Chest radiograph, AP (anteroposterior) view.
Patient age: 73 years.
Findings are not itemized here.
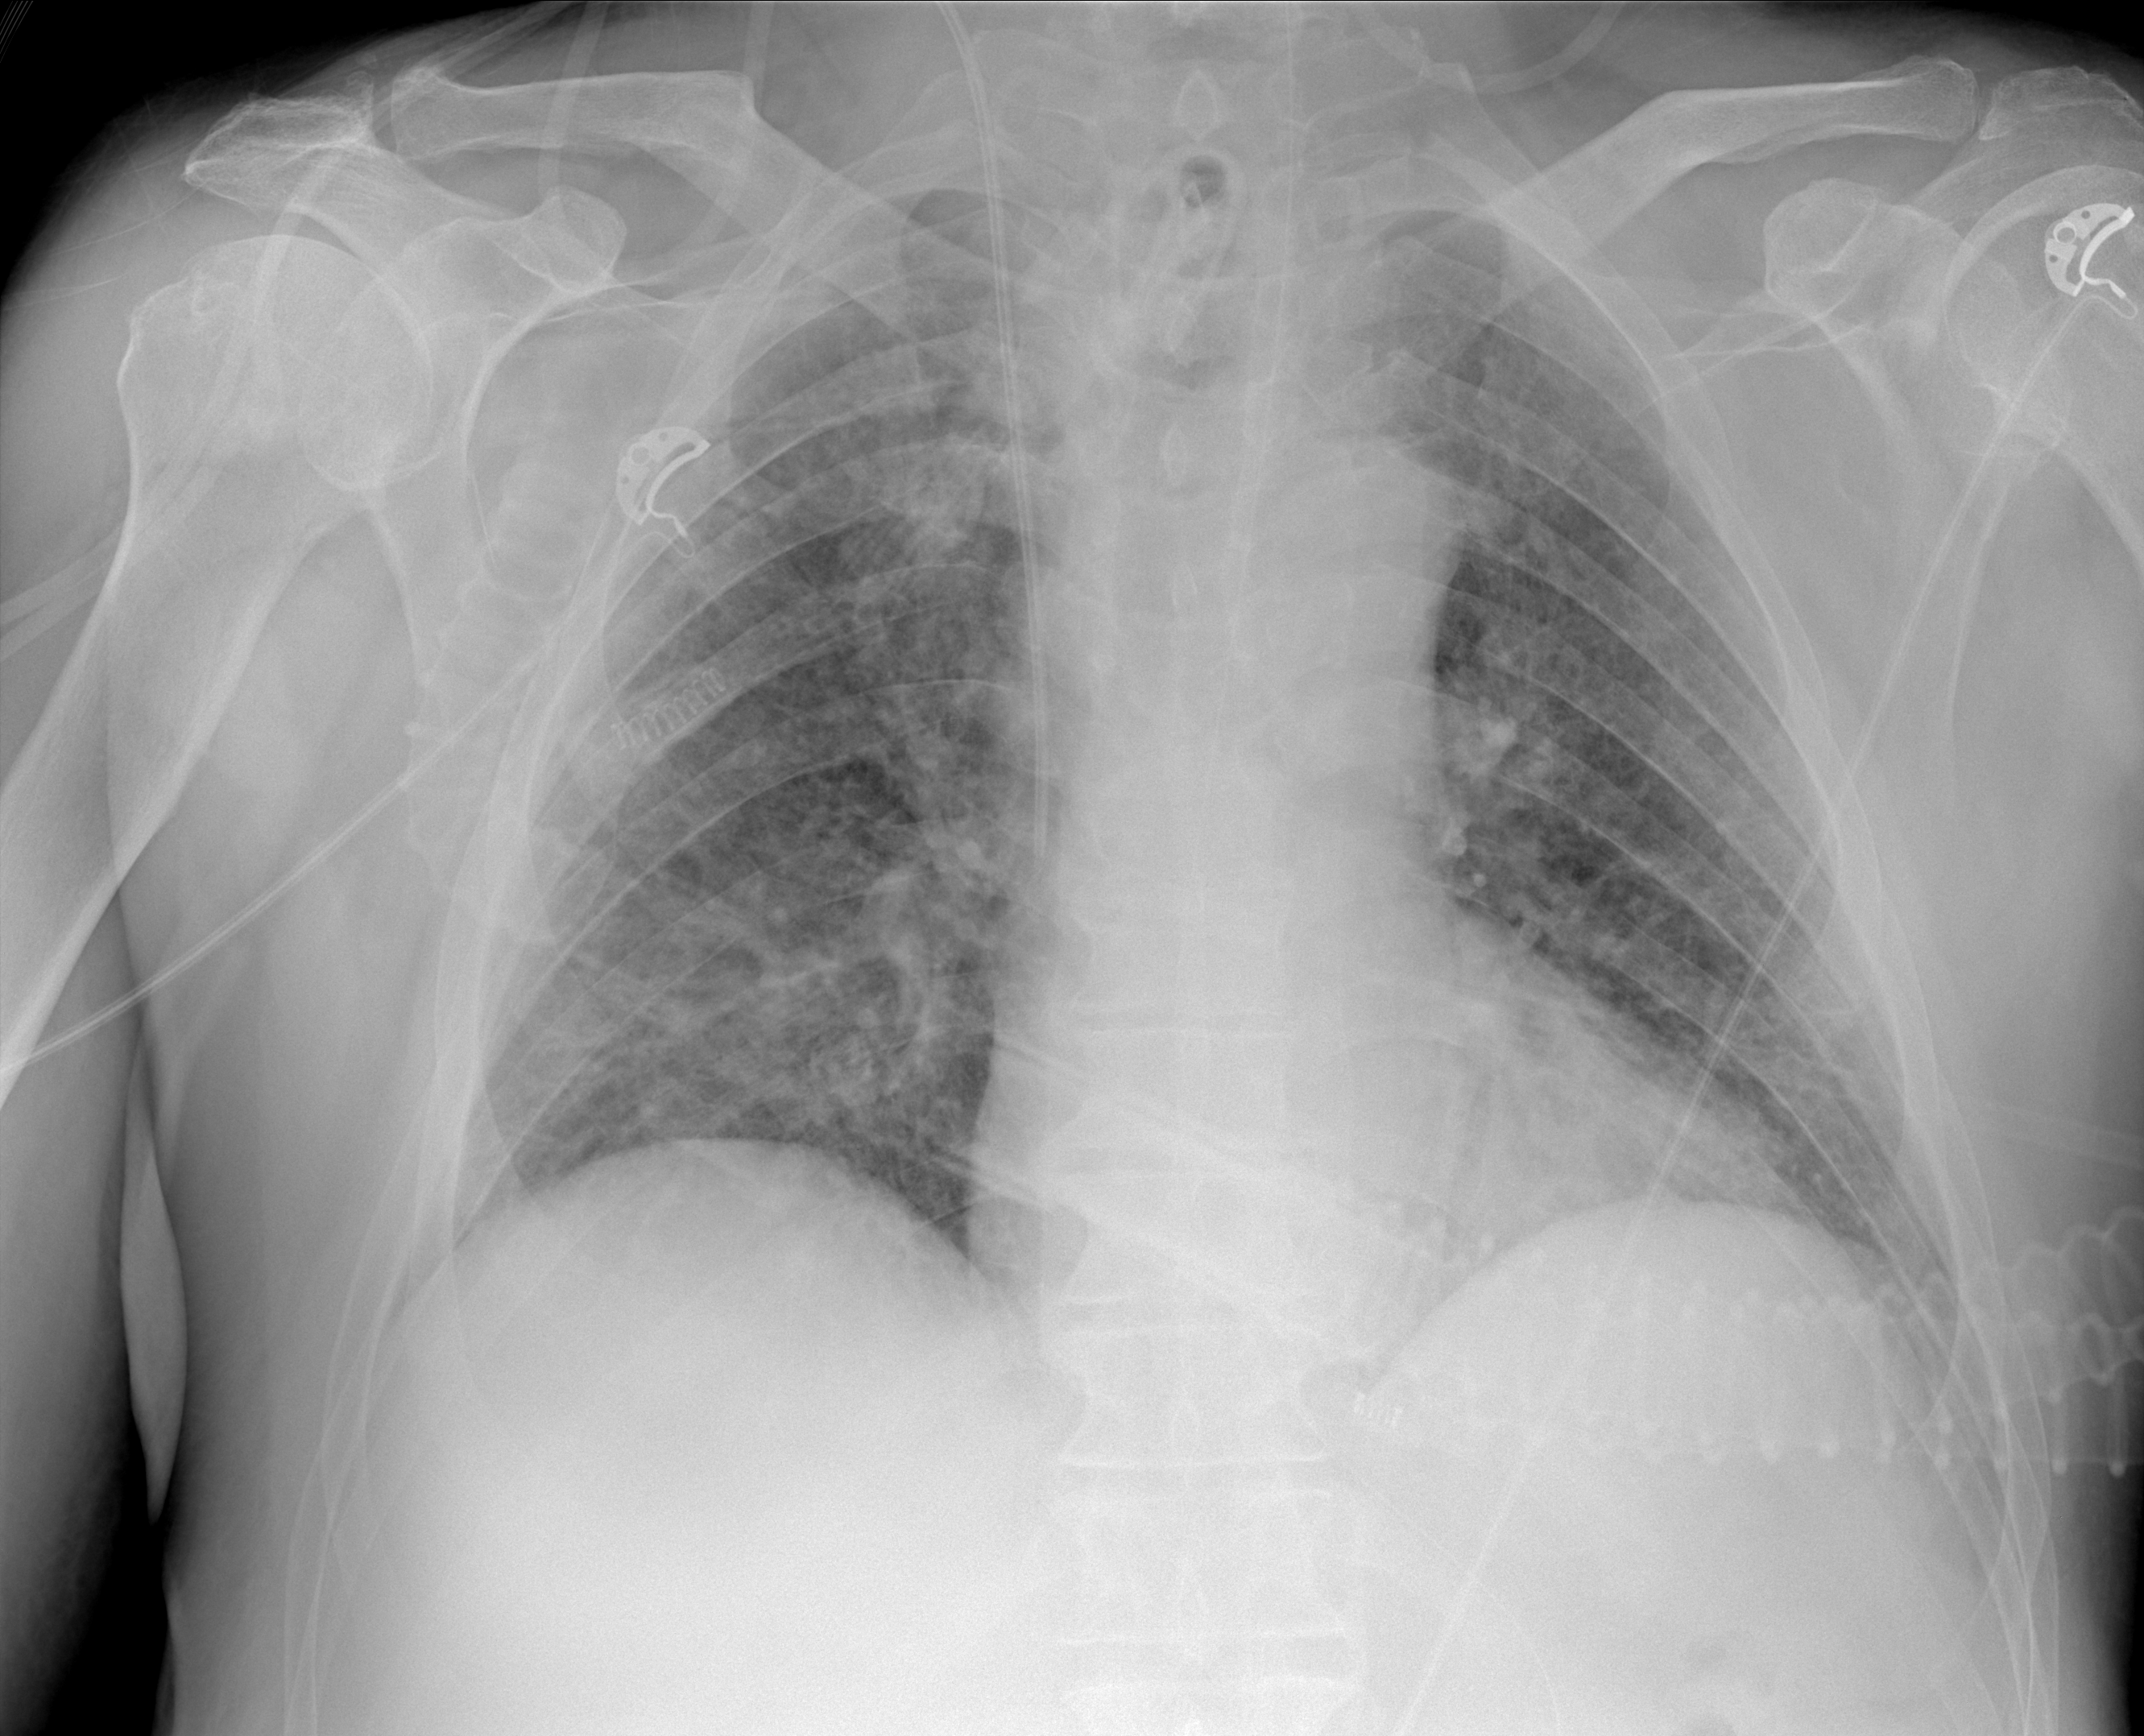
Sex: male
COVID-19 swab: positive (virus detected)
Radiologist review: abnormal (finding recorded)